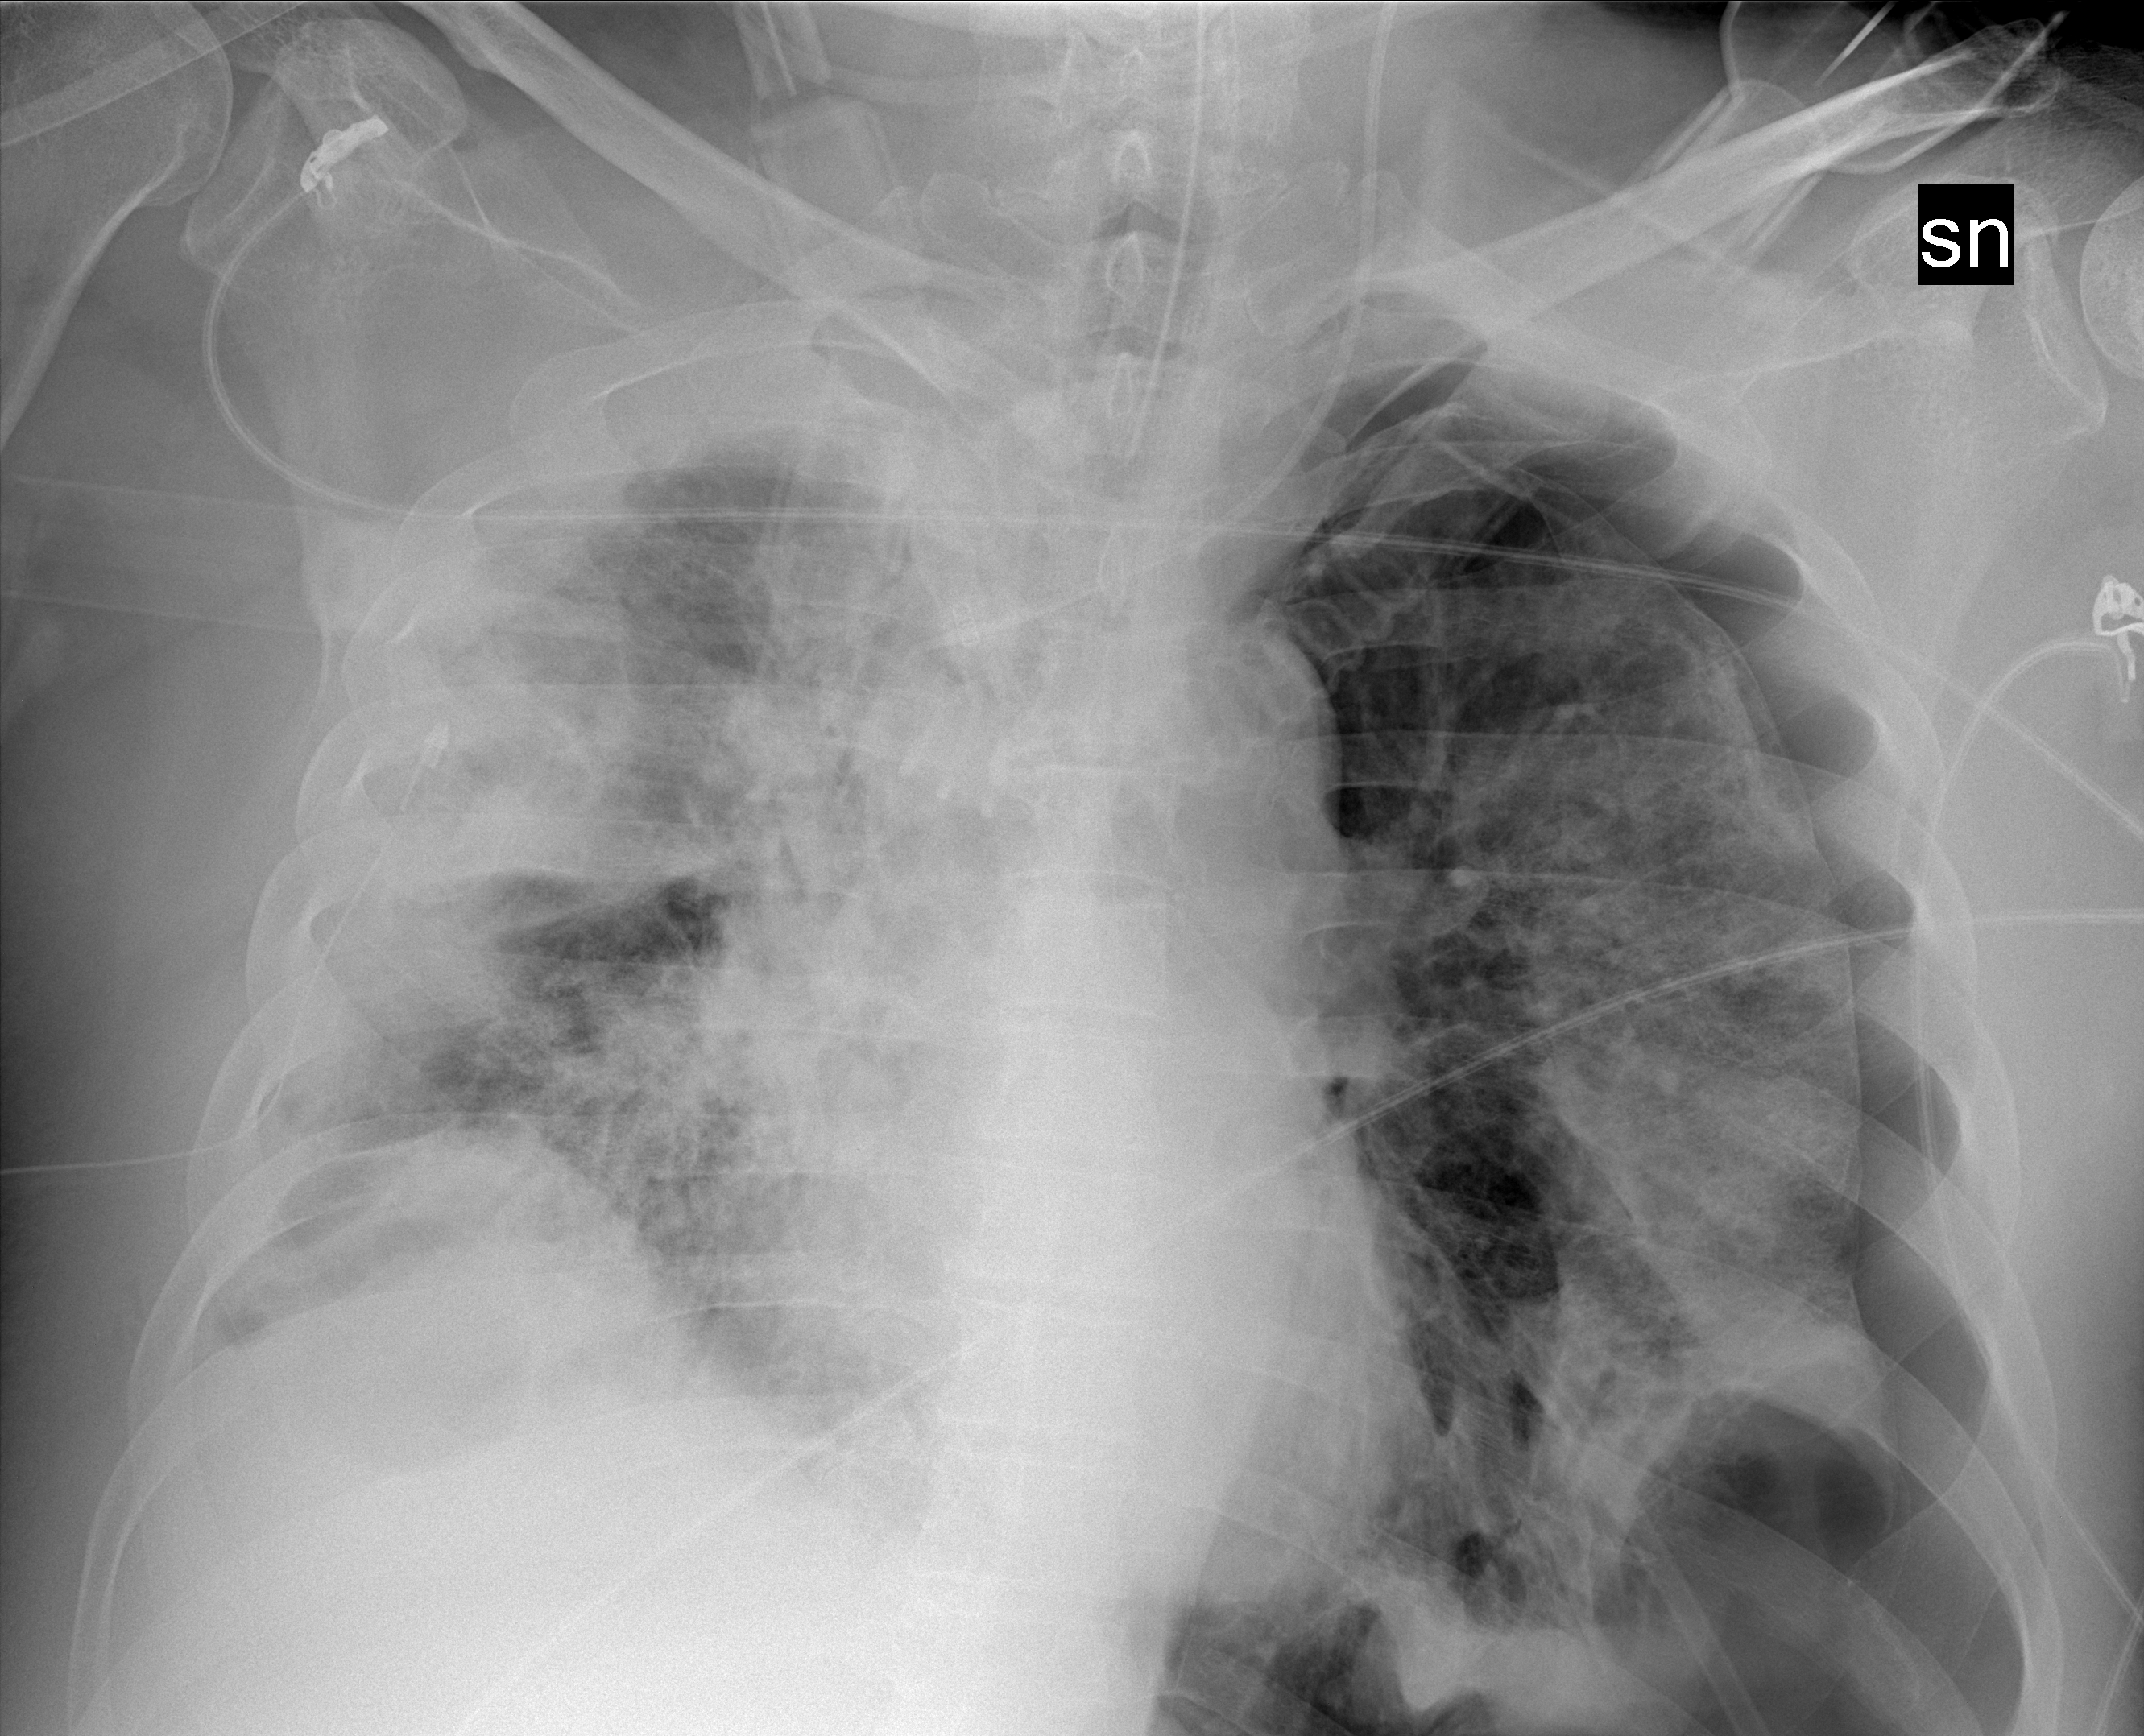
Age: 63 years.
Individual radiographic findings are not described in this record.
{
  "exam": "chest radiograph",
  "projection": "AP",
  "sex": "male",
  "covid19_swab": "positive",
  "radiologist_review": "abnormal (finding recorded)"
}